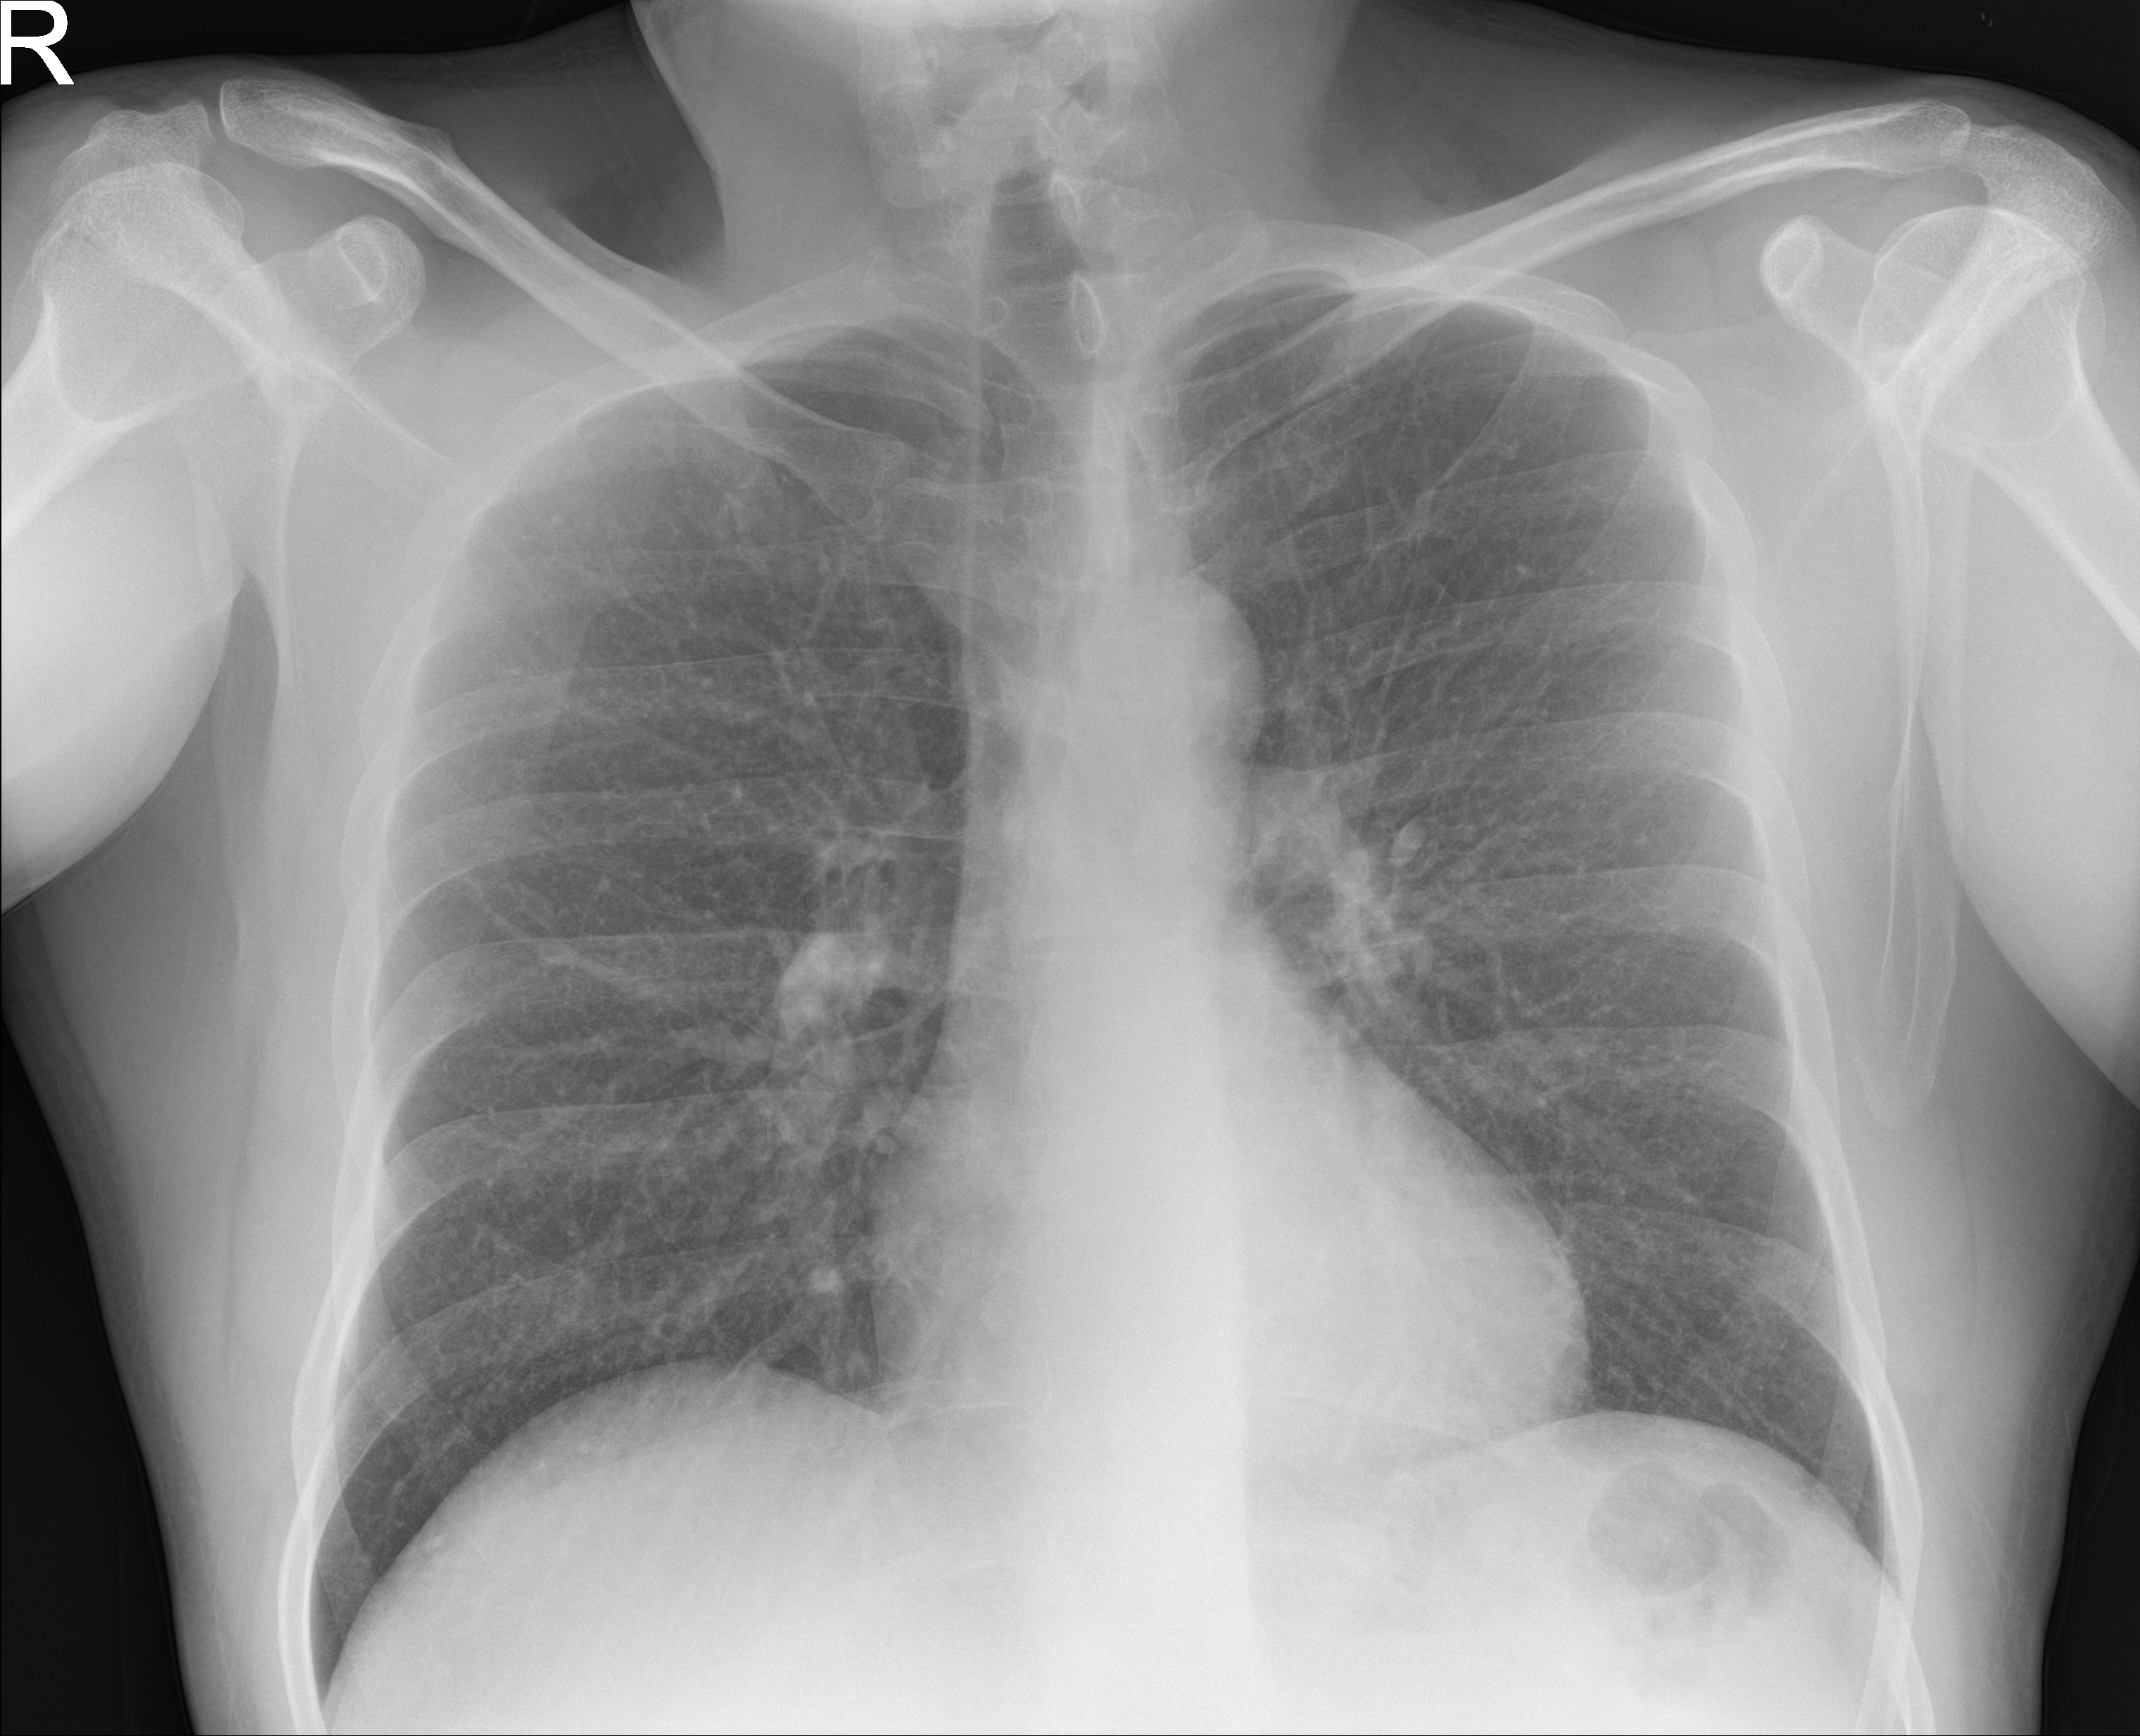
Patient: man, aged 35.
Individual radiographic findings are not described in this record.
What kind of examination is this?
Radiograph of the thorax, PA (posteroanterior) projection.
A nasopharyngeal swab did not detect SARS-CoV-2 in this patient.